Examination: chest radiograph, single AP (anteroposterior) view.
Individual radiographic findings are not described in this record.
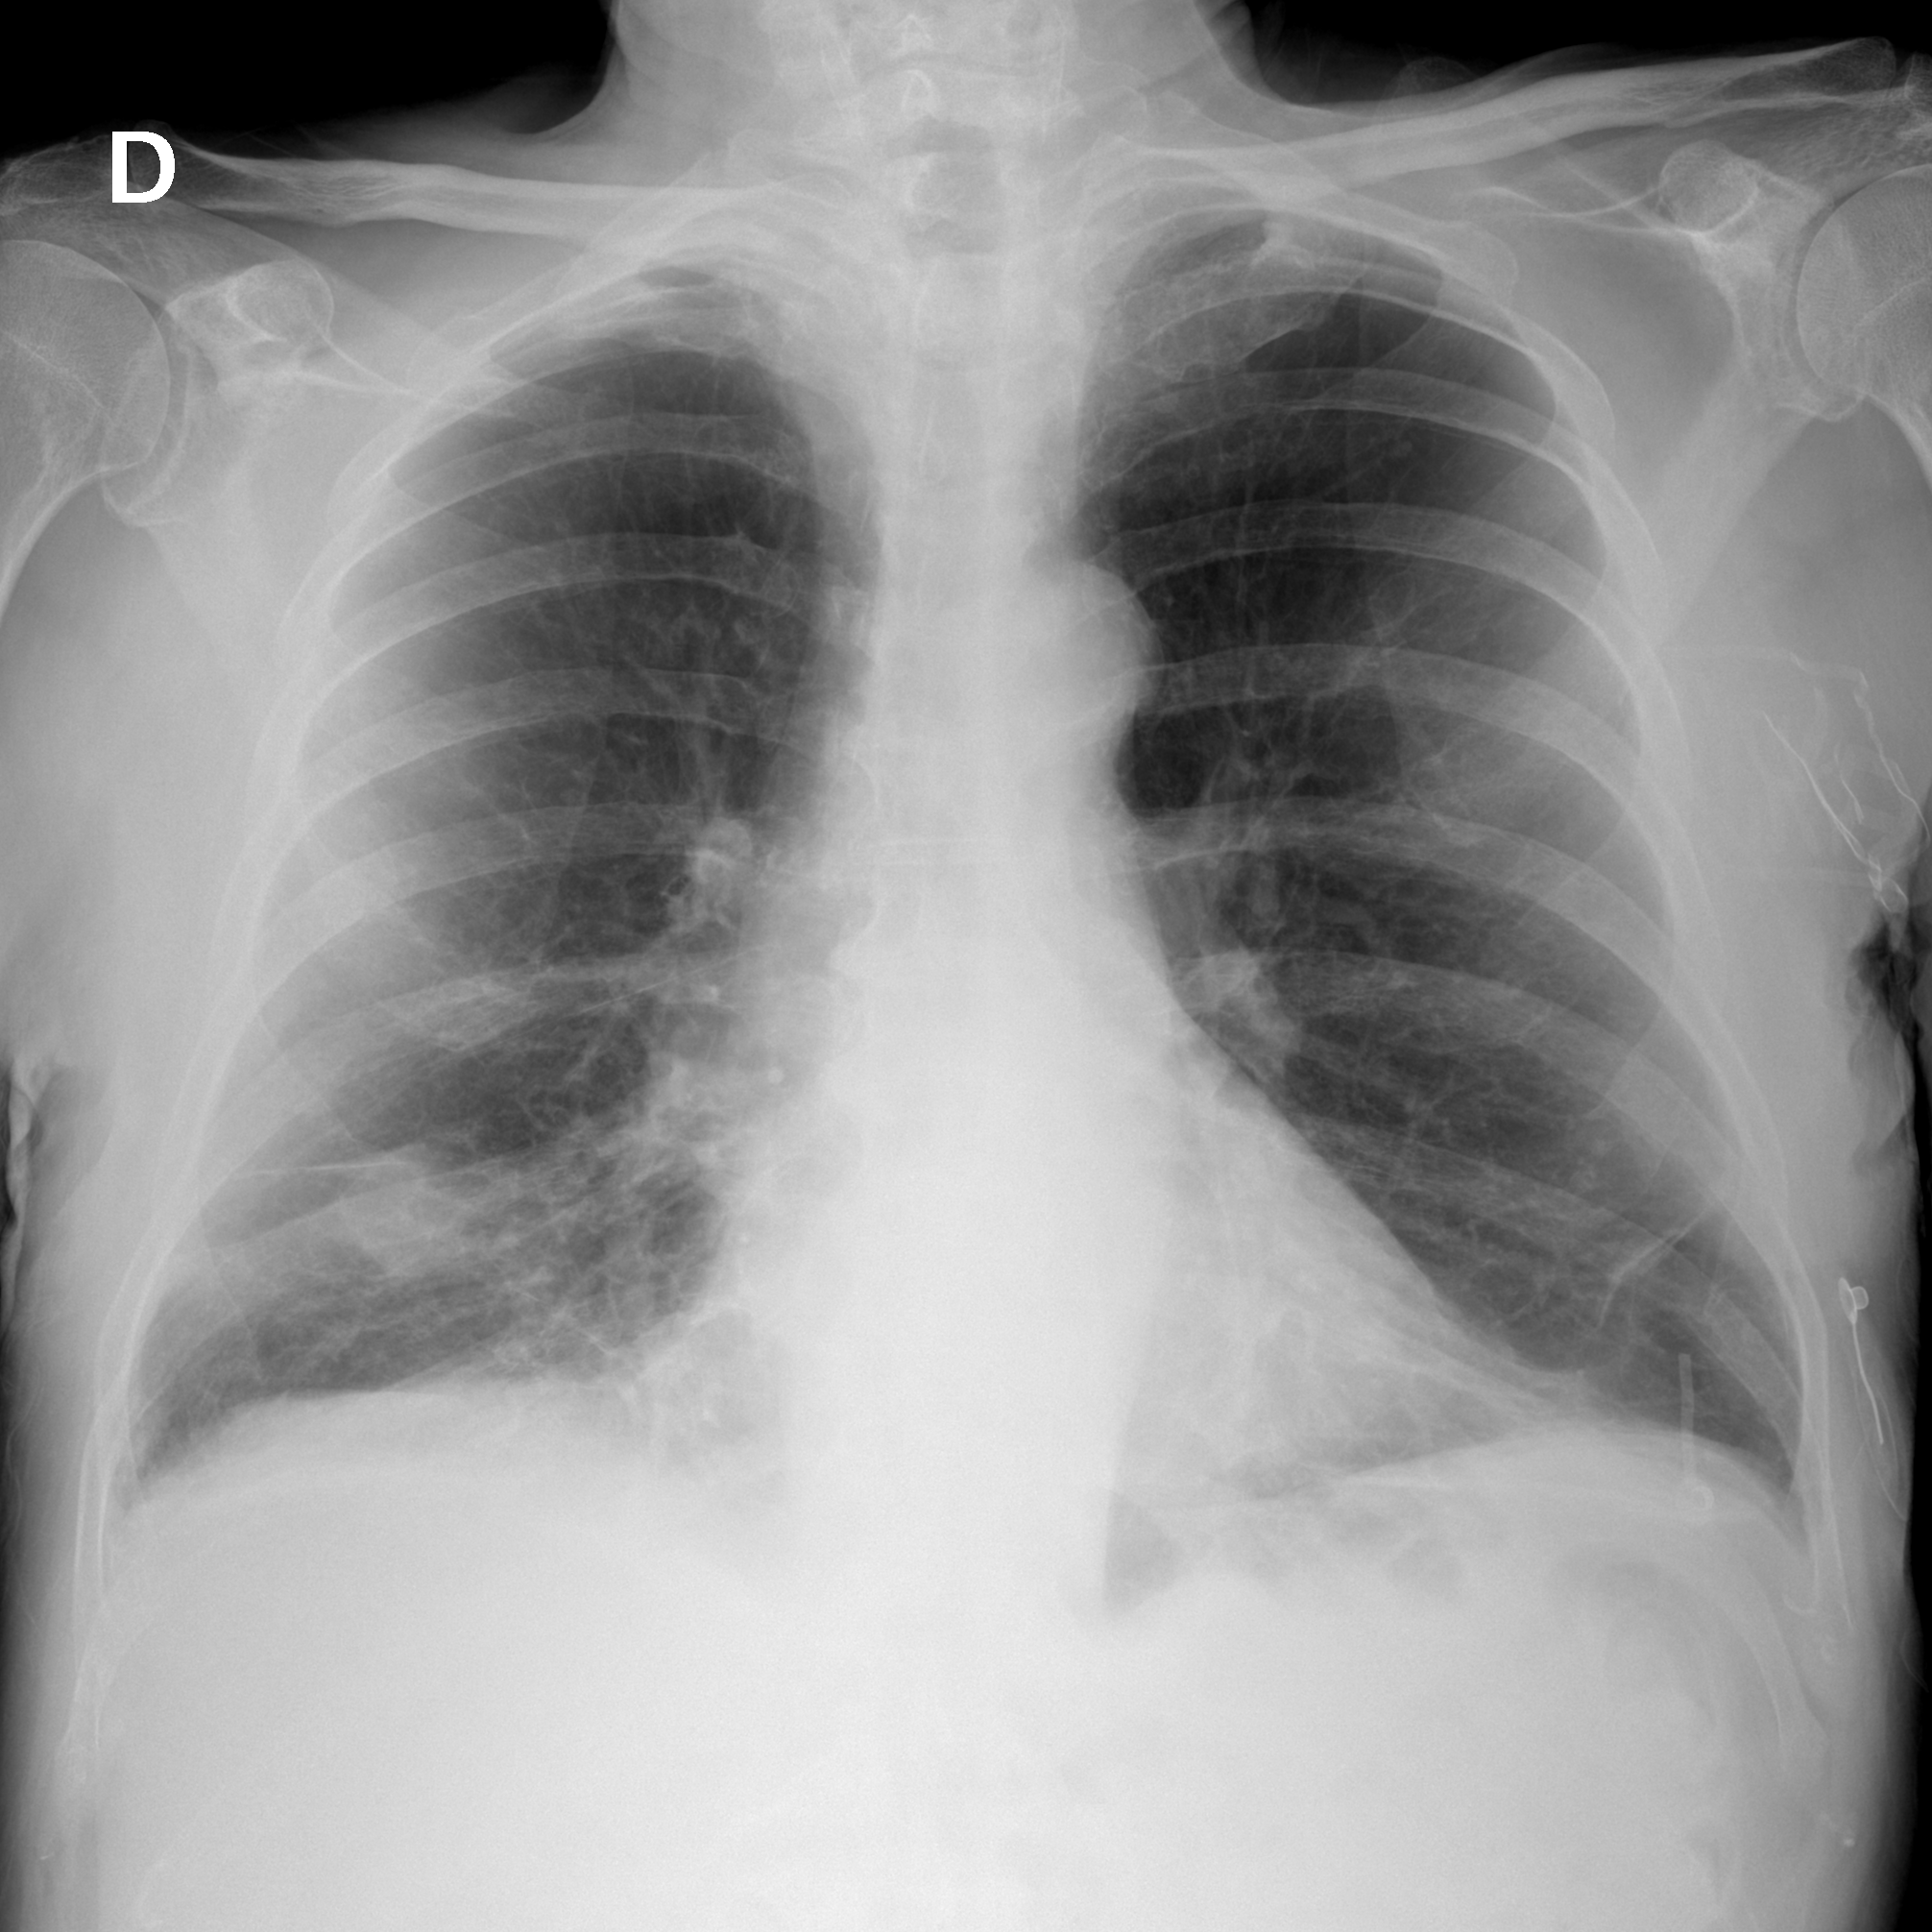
The nasopharyngeal swab was positive for SARS-CoV-2.